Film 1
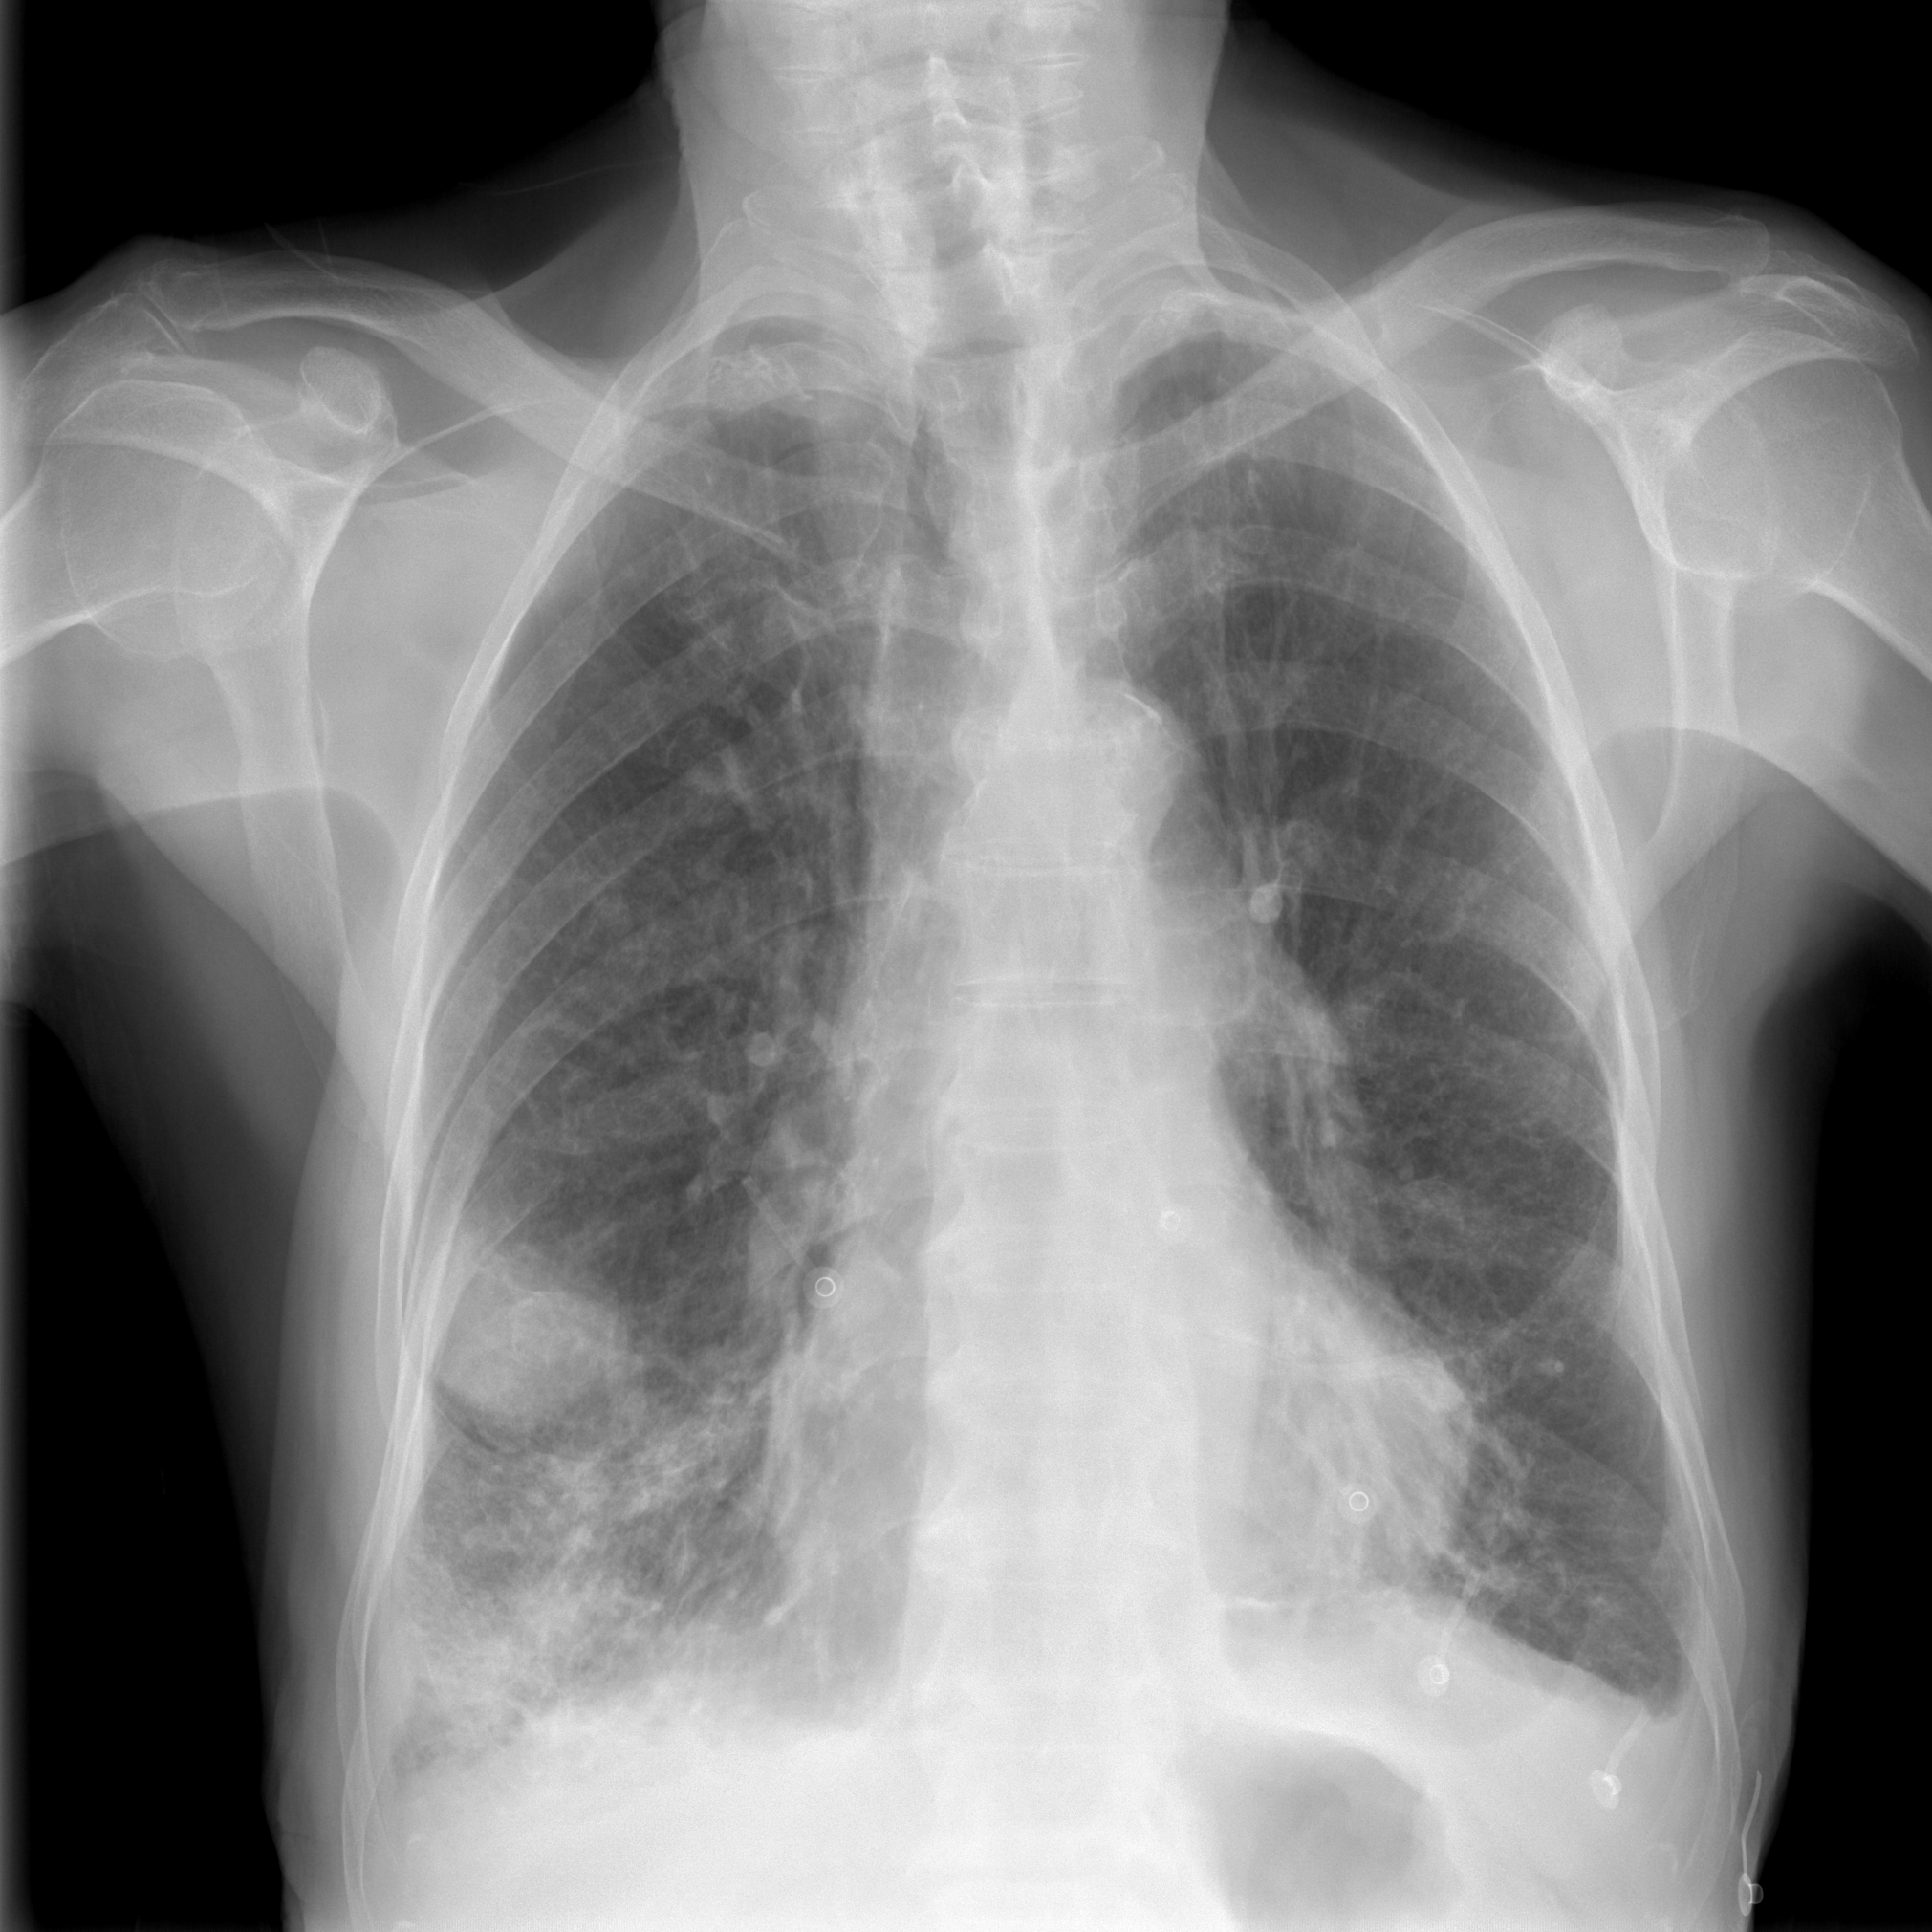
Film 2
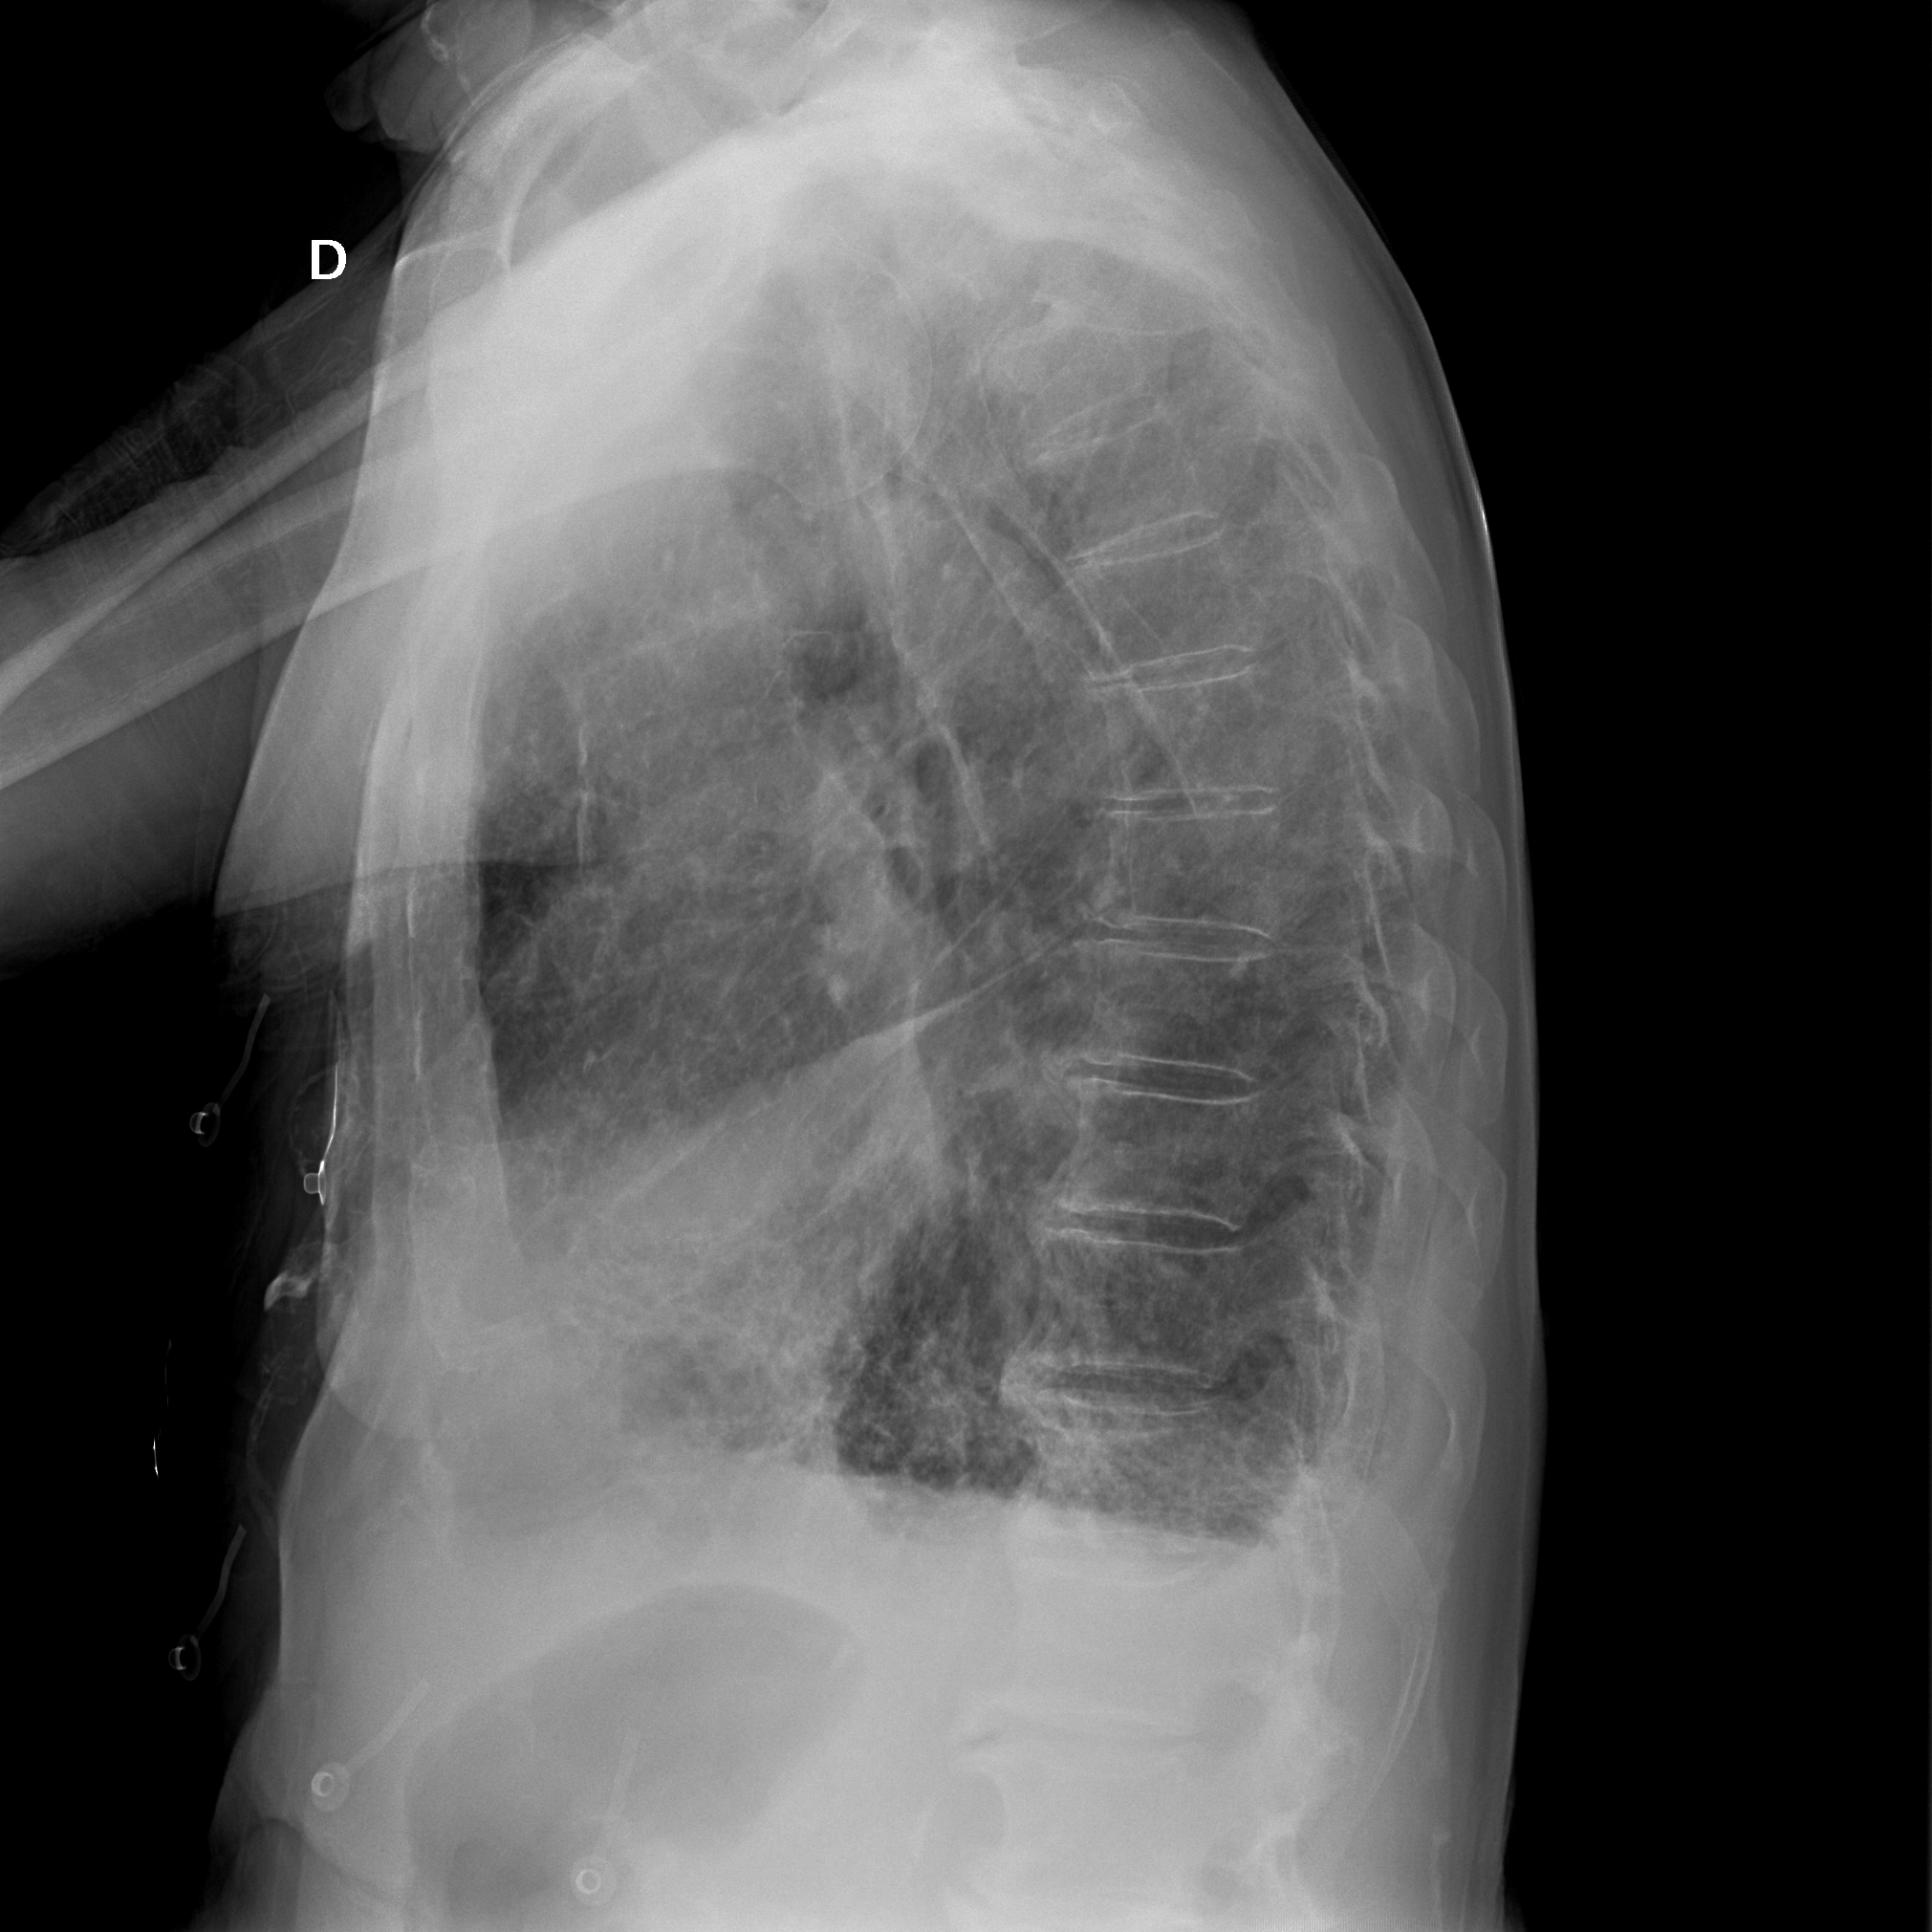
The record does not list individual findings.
{"study": "chest X-ray", "view": "PA (Film 1), lateral (Film 2)", "sars_cov_2_swab": "negative (virus not detected)", "finding_label": "abnormal finding present"}